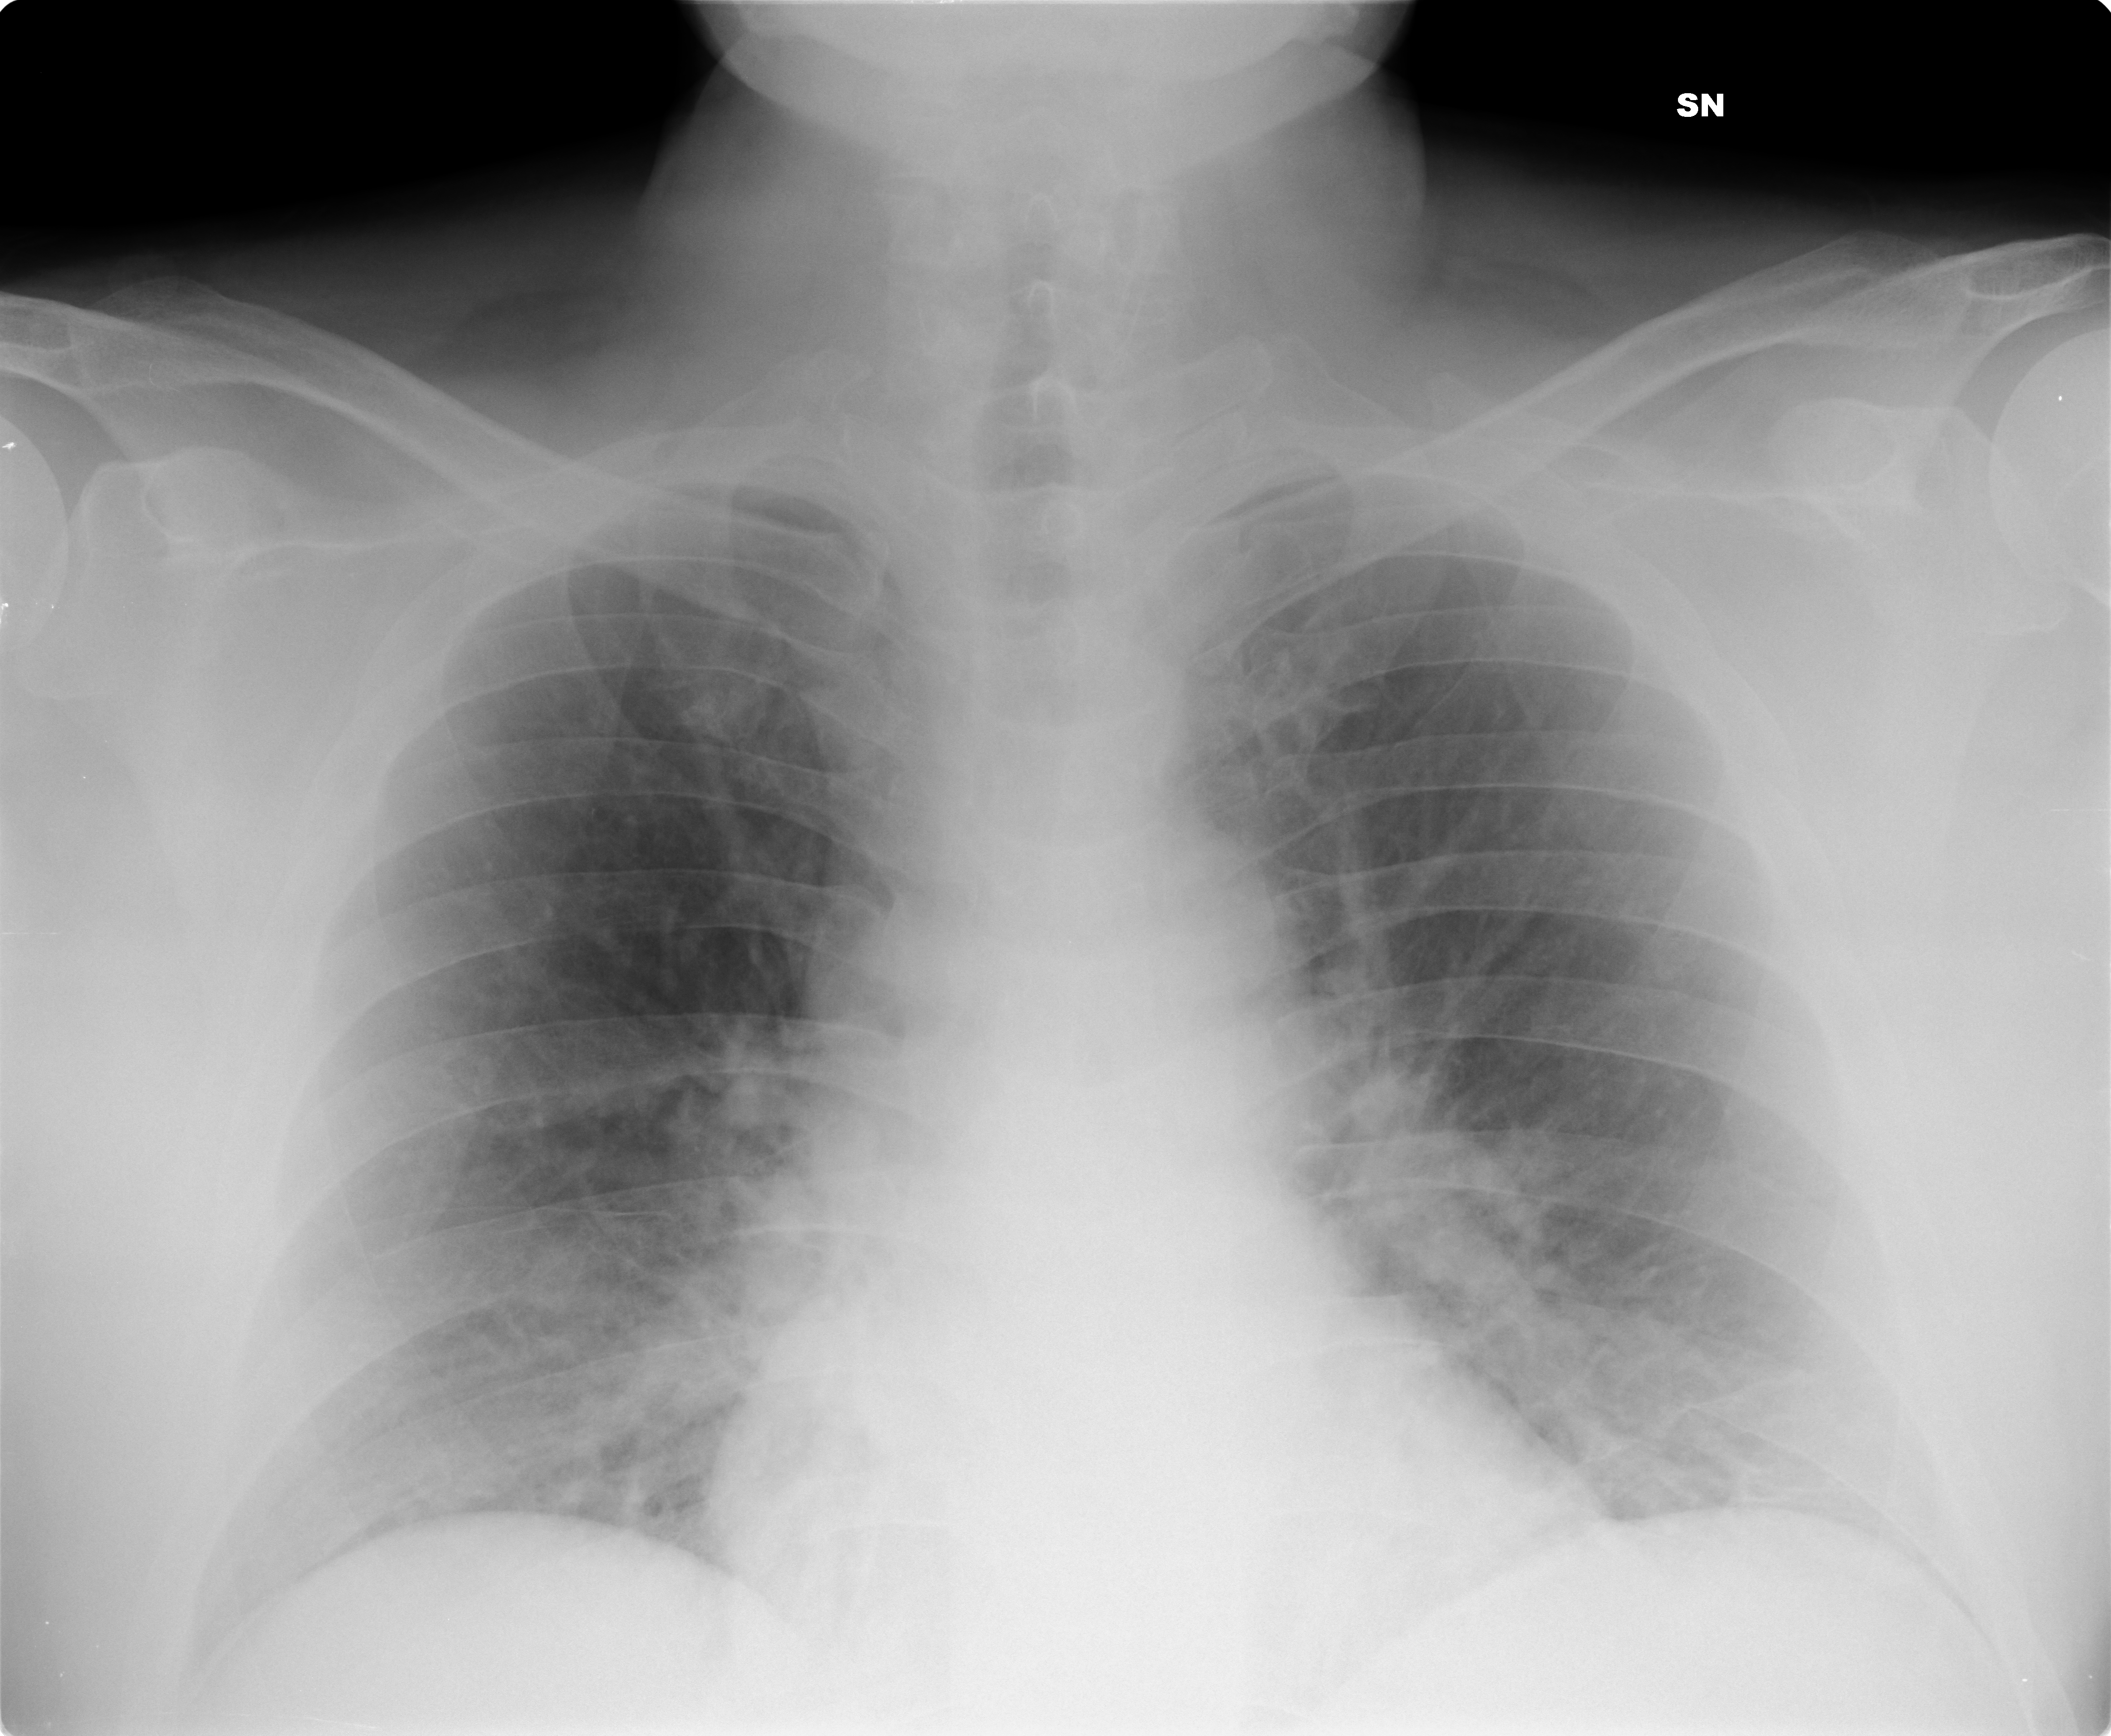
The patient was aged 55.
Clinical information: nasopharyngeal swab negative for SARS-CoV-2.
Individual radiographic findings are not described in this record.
Study: CXR
Patient sex: male
Radiologists' label: abnormal finding present